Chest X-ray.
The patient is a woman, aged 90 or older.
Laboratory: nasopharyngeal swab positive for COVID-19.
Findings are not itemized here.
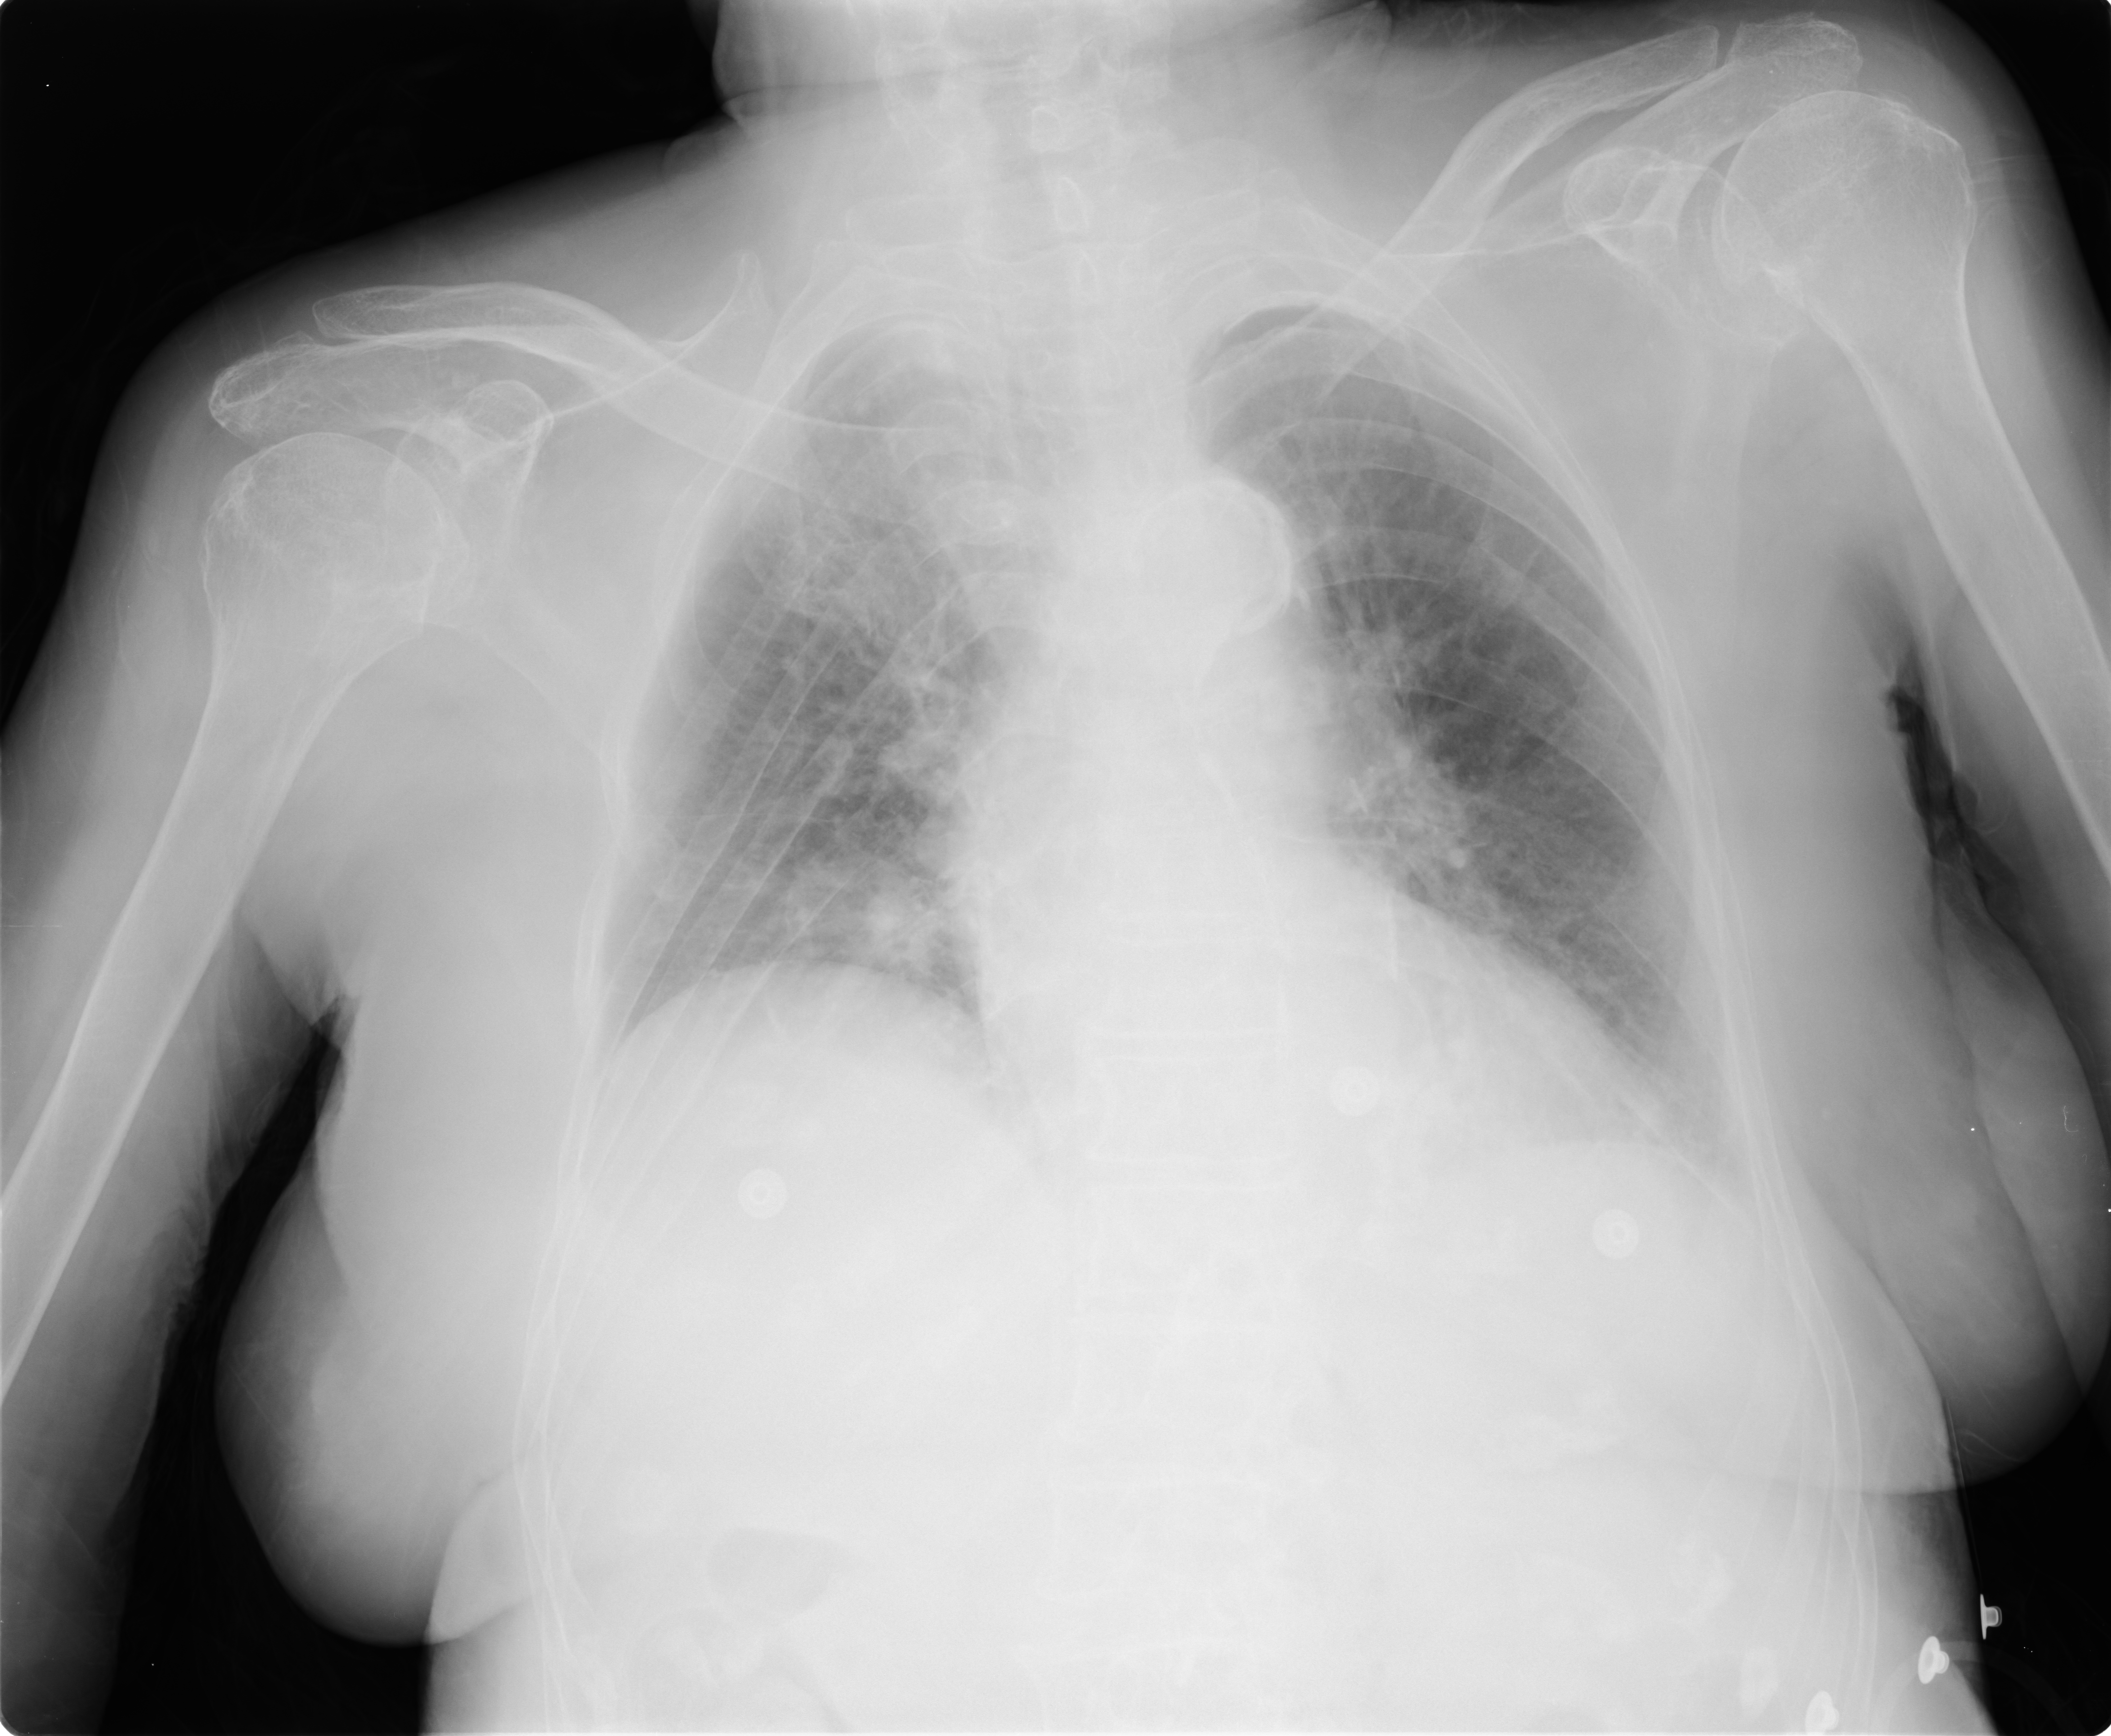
Review by radiologists found no apparent lung pathology.